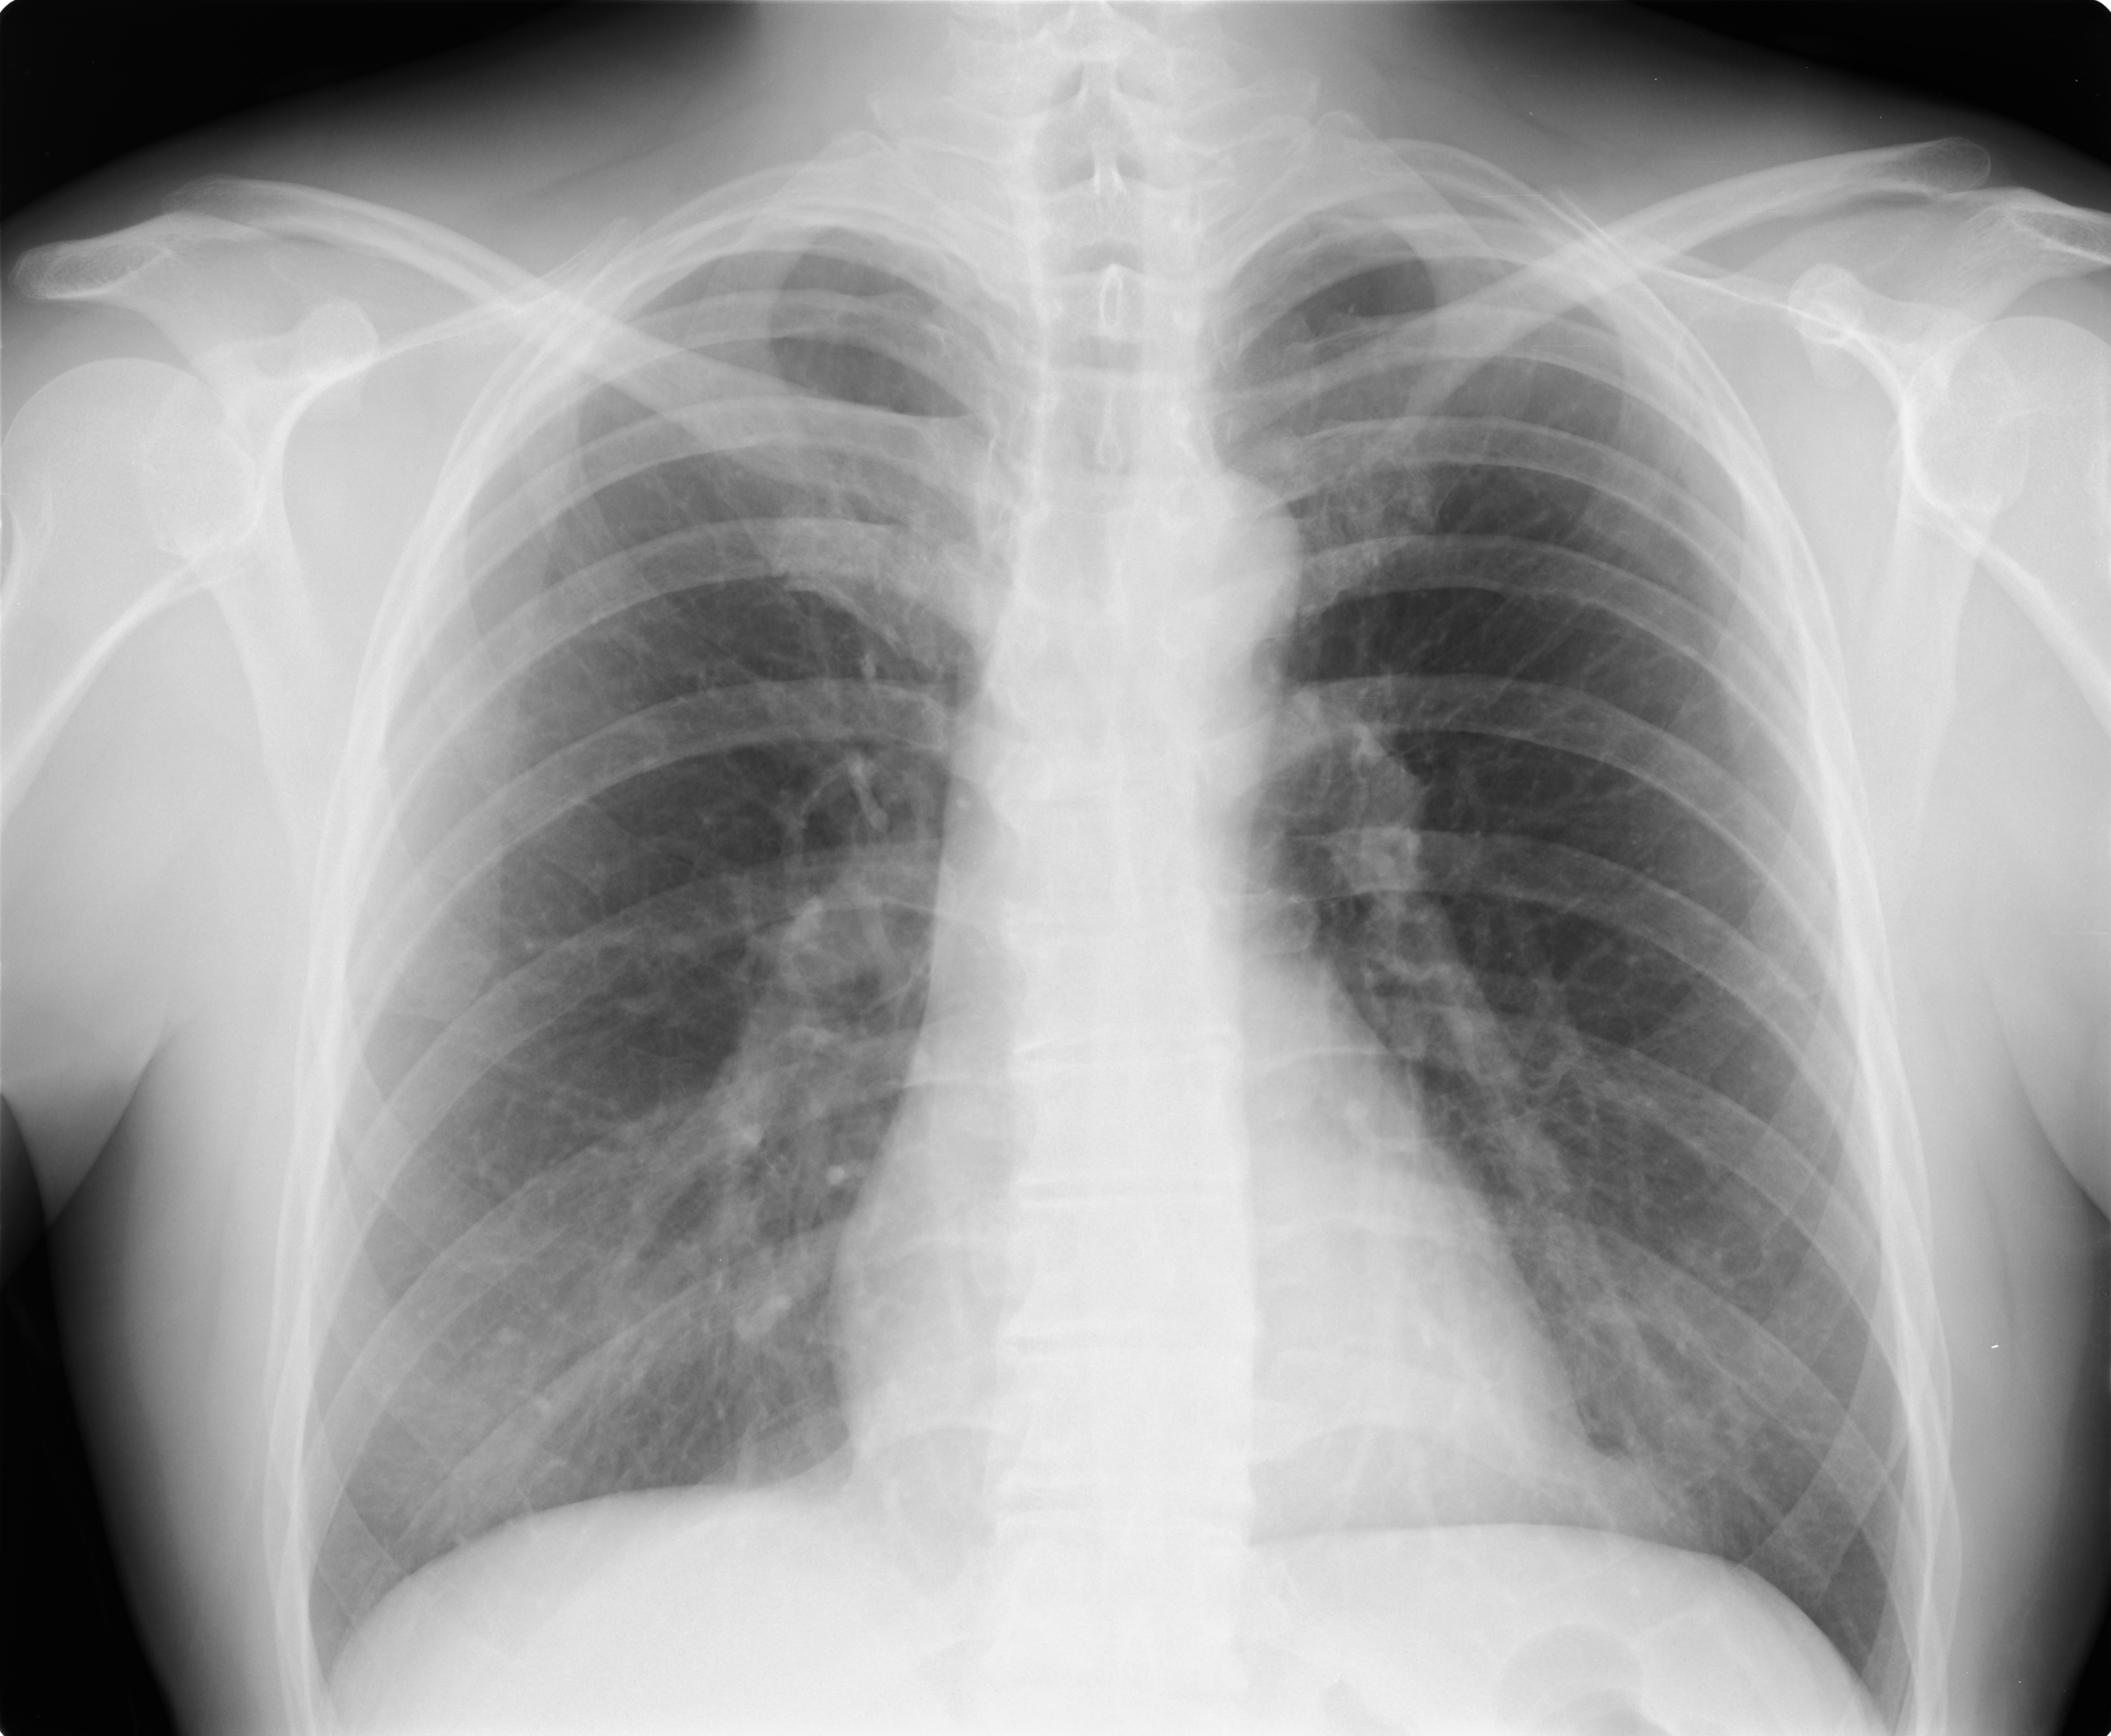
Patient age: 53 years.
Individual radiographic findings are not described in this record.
{
  "exam": "CXR",
  "sex": "male",
  "radiologist_review": "no apparent lung abnormality",
  "covid19_swab": "negative (virus not detected)"
}